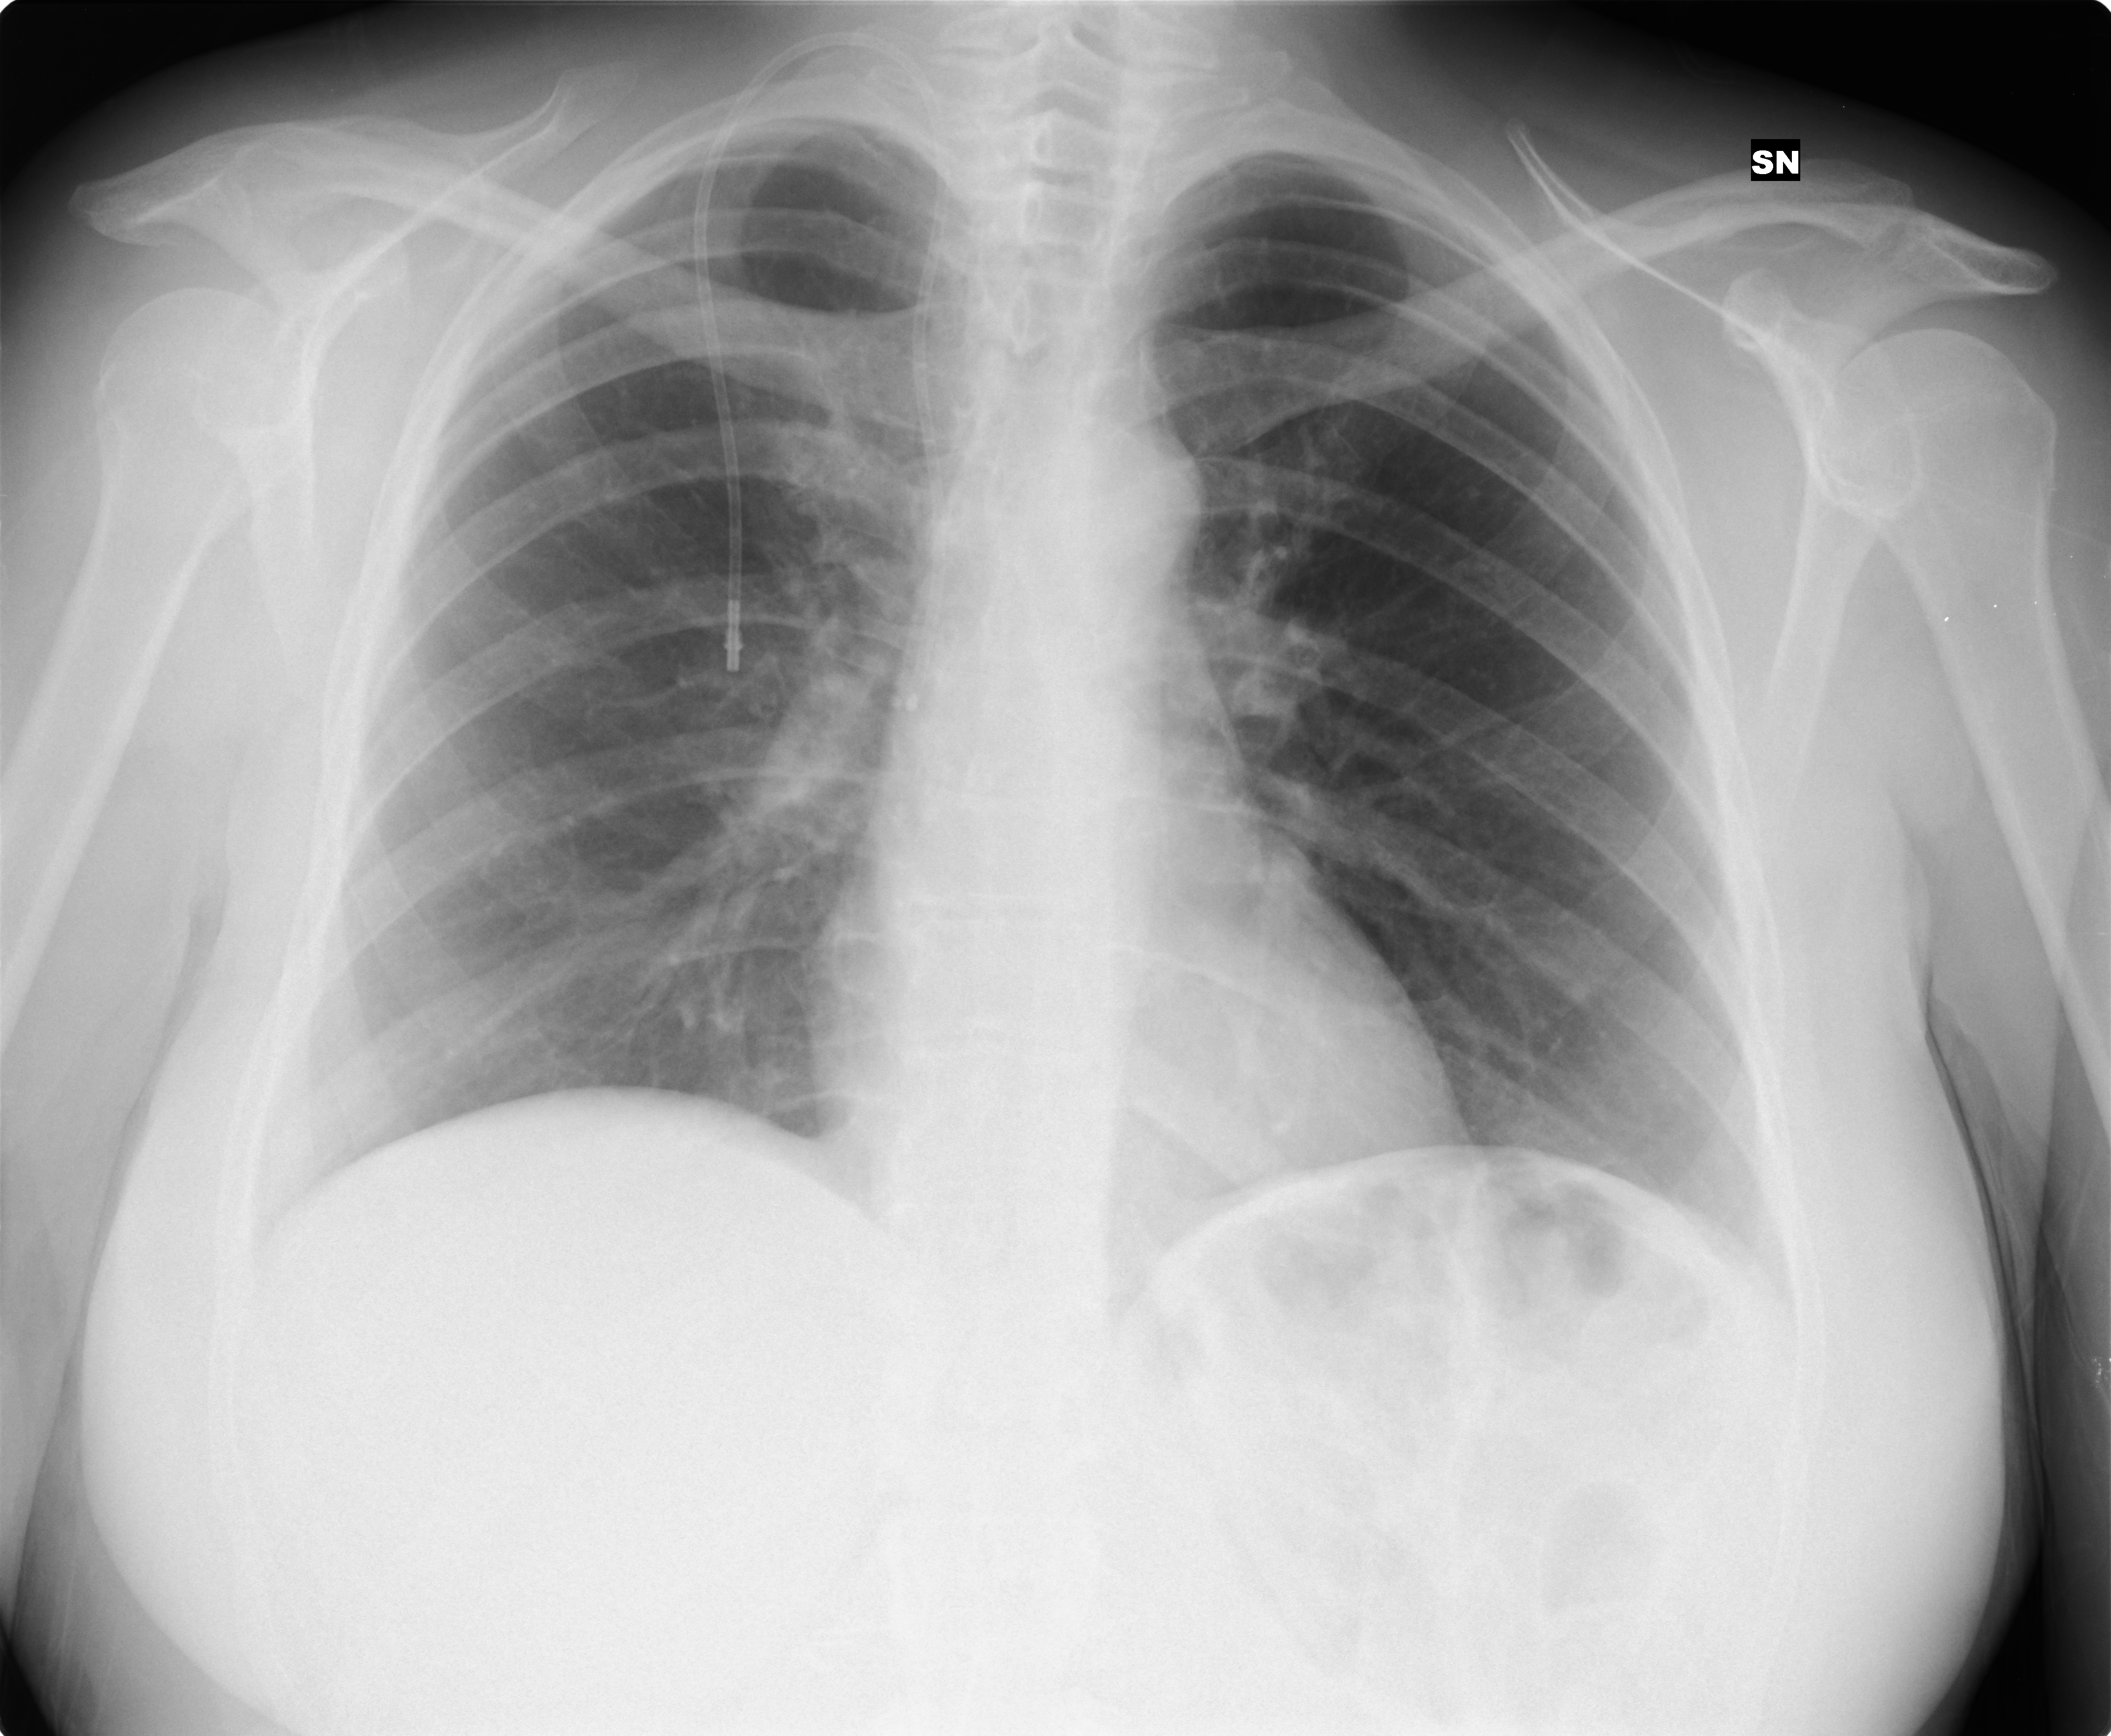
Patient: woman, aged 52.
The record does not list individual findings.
Chest X-ray (CXR).
COVID-19 swab result:
Negative.
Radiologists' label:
No apparent lung abnormality.